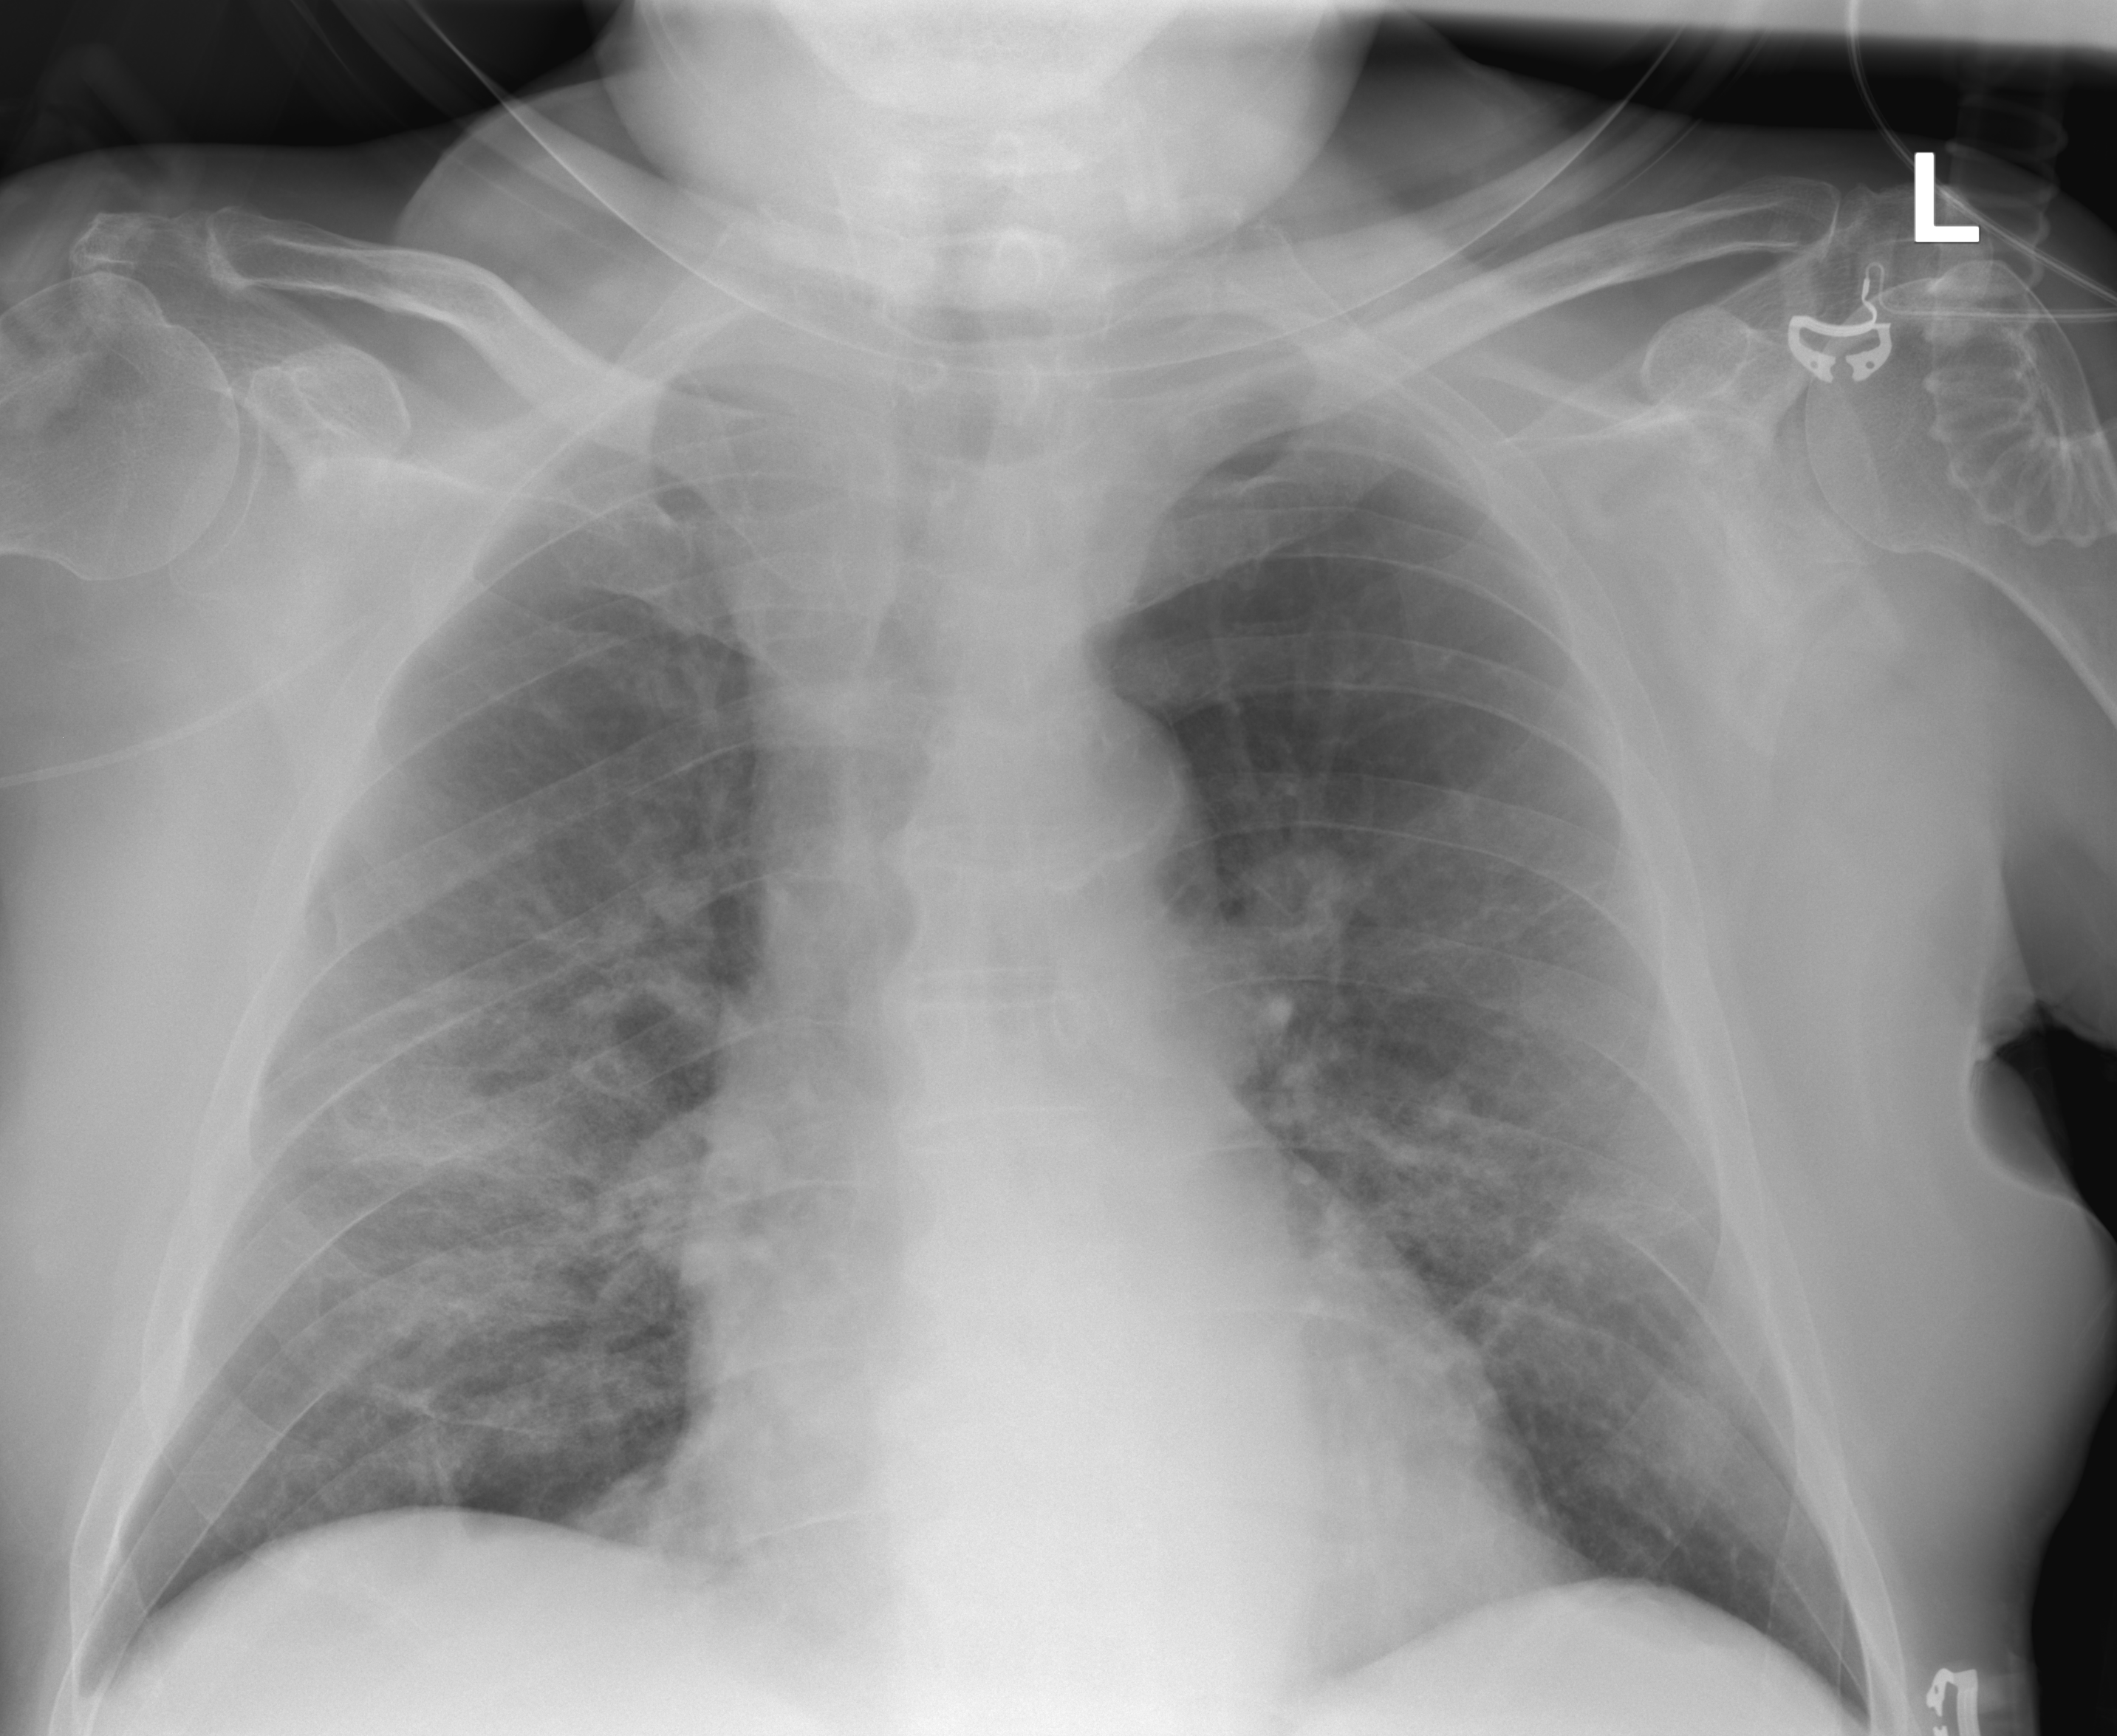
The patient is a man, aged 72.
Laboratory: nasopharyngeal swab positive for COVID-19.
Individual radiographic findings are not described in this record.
Chest radiograph, anteroposterior (AP) view.
The examination was classed as showing a radiological finding.